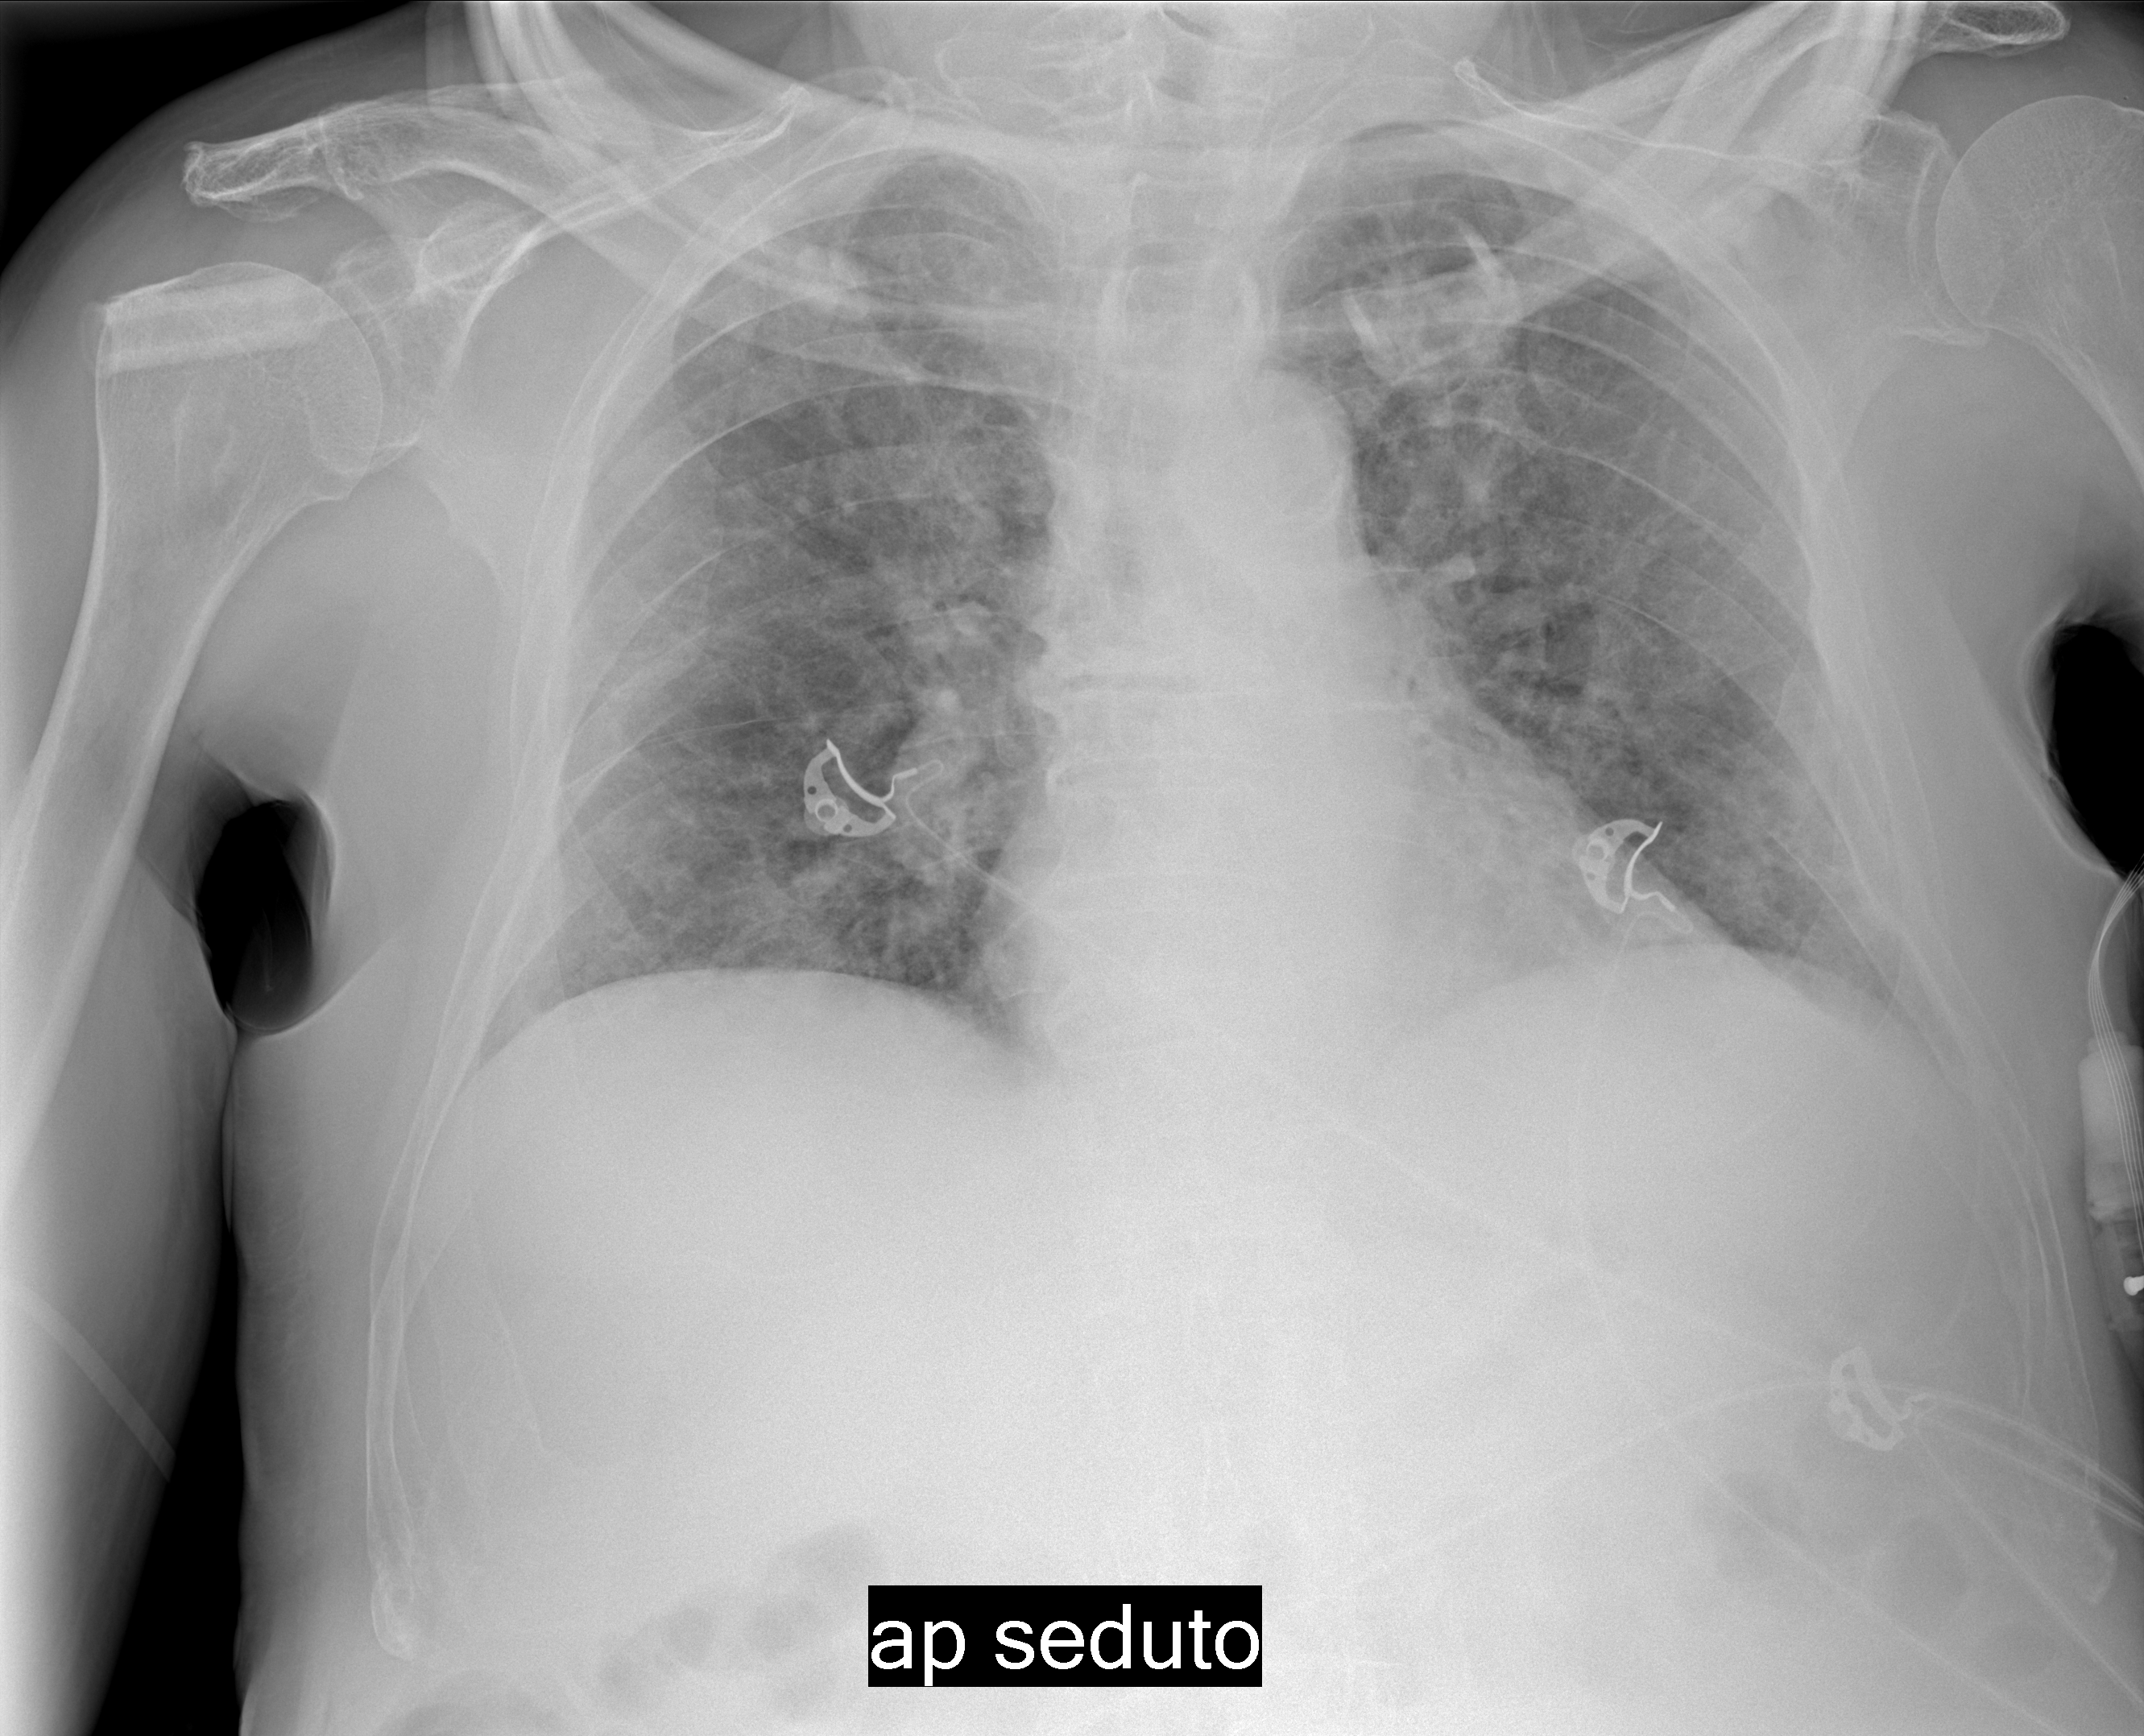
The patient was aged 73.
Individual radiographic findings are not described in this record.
Study: chest X-ray
View: anteroposterior (AP)
Patient sex: male
Radiologists' label: abnormal (finding recorded)
SARS-CoV-2 swab result: positive (virus detected)